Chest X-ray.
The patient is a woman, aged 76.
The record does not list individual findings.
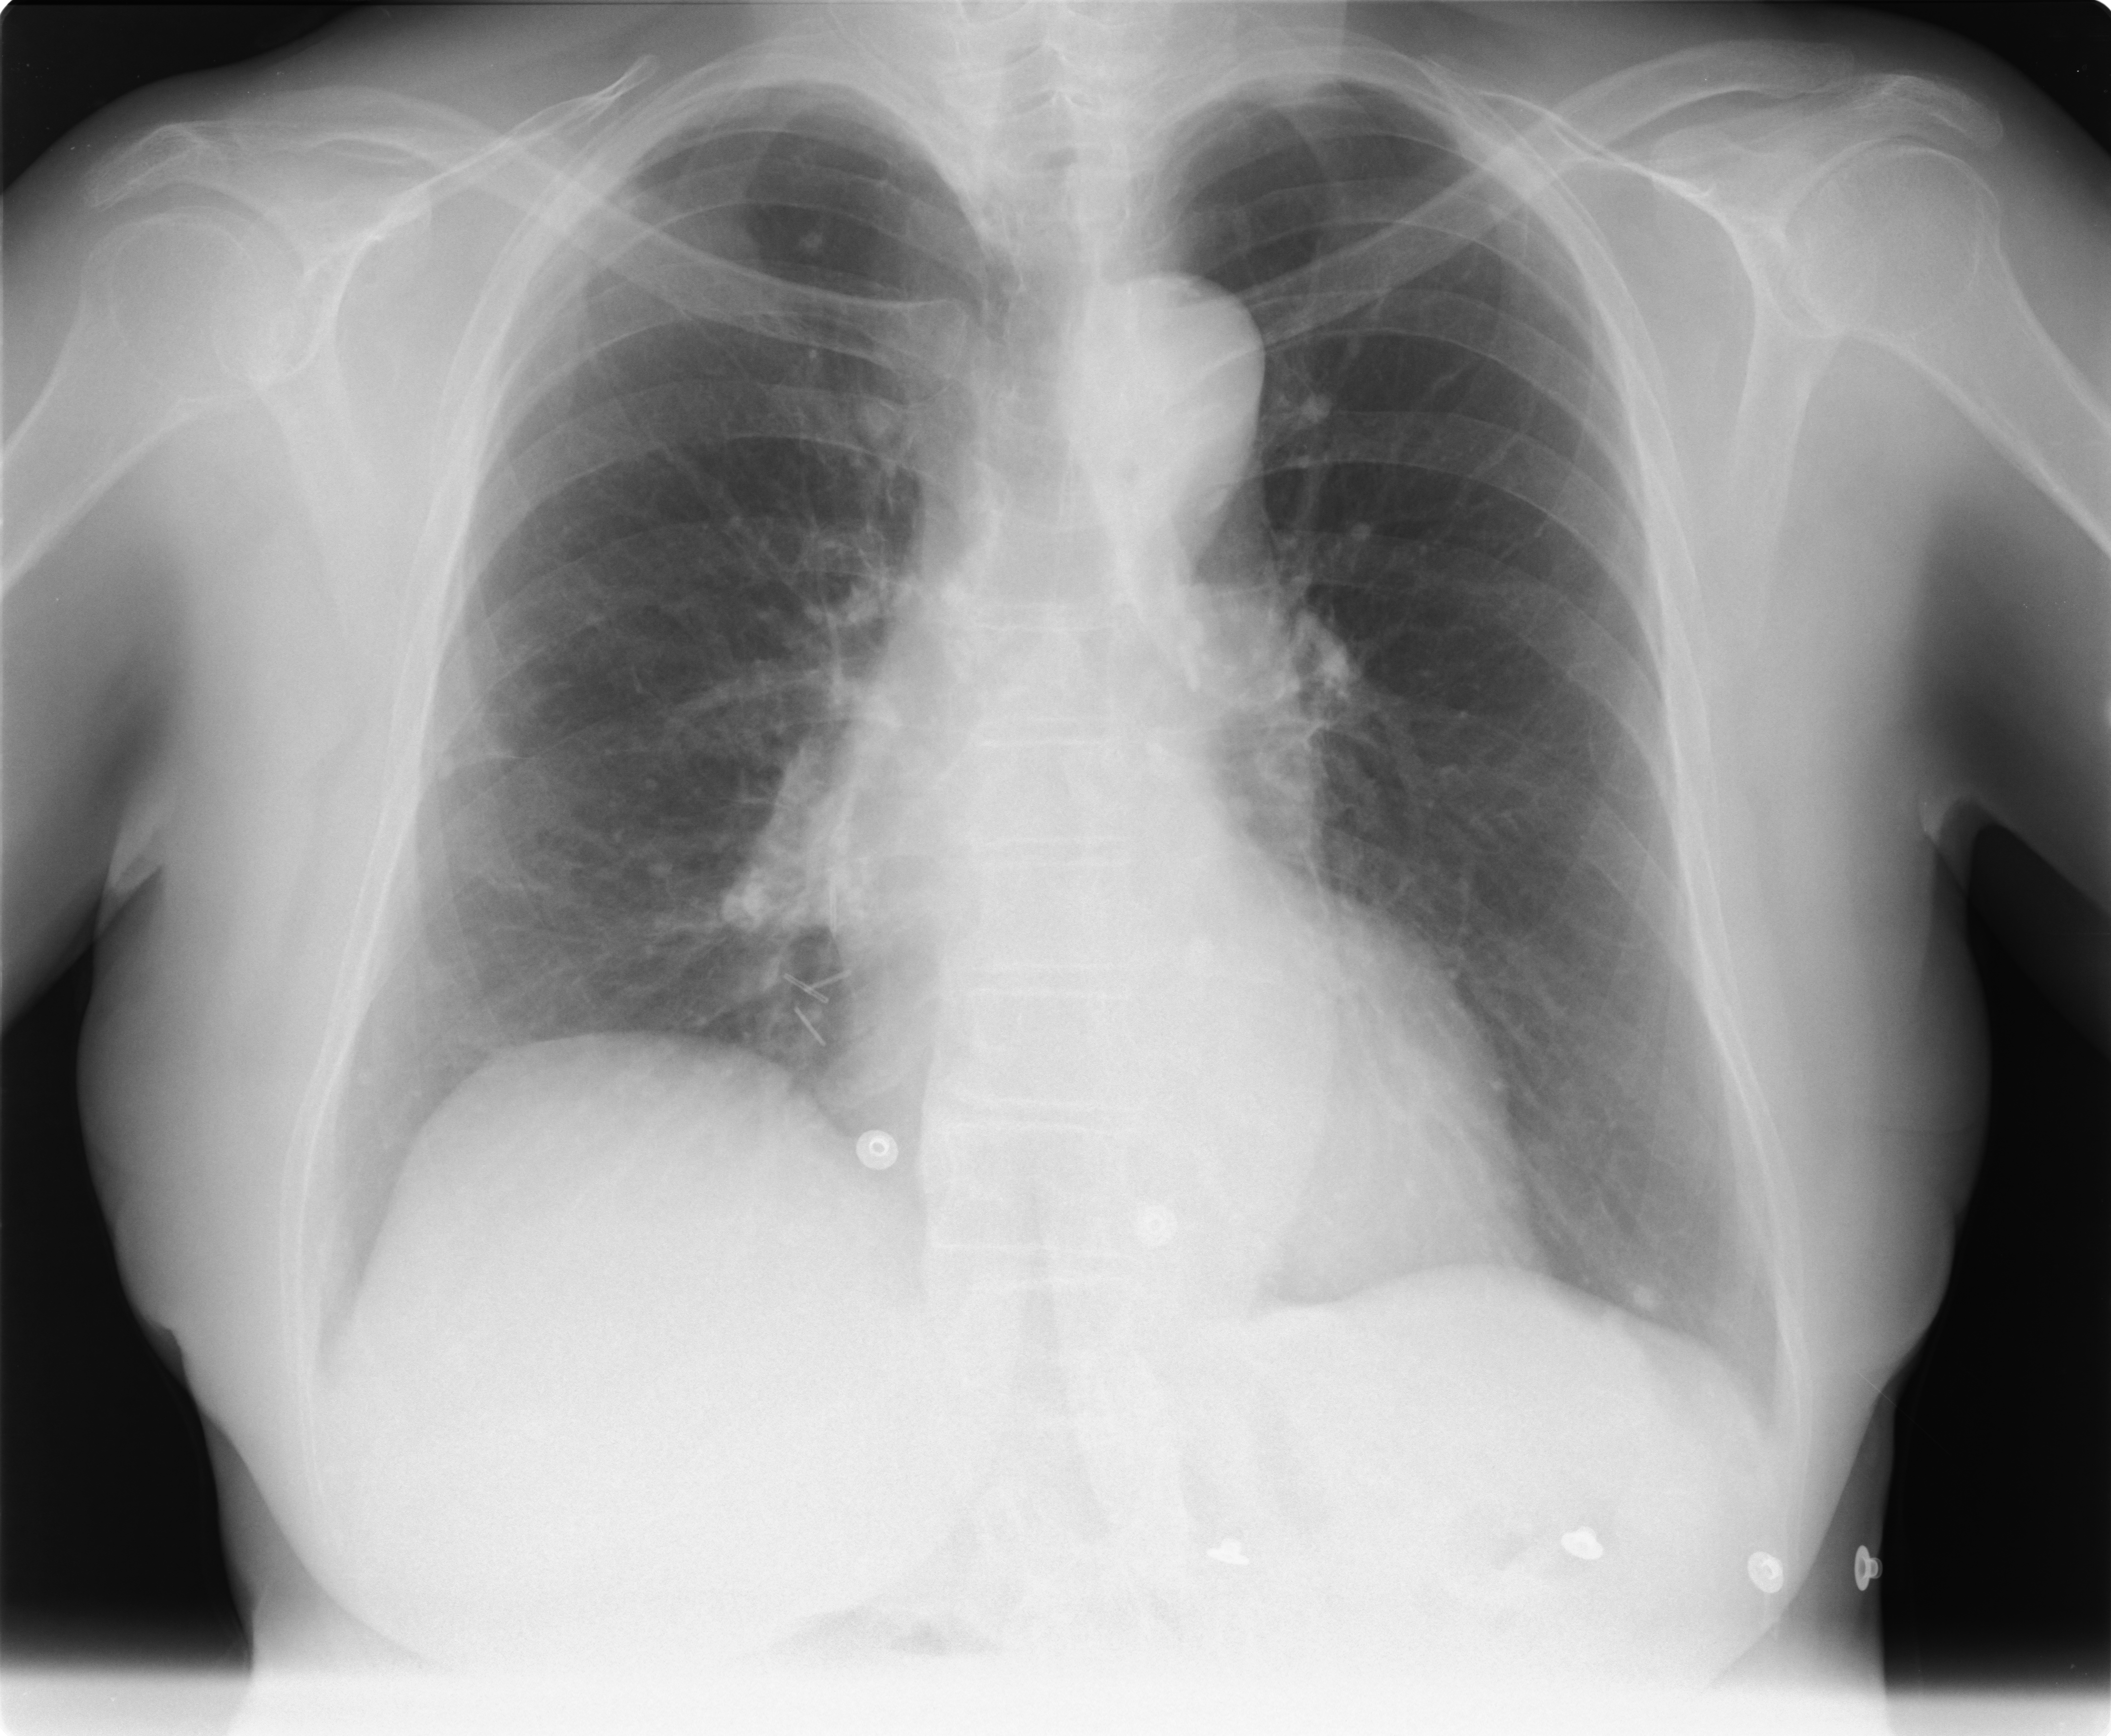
Review by radiologists found no apparent lung pathology.
A nasopharyngeal swab did not detect SARS-CoV-2 in this patient.